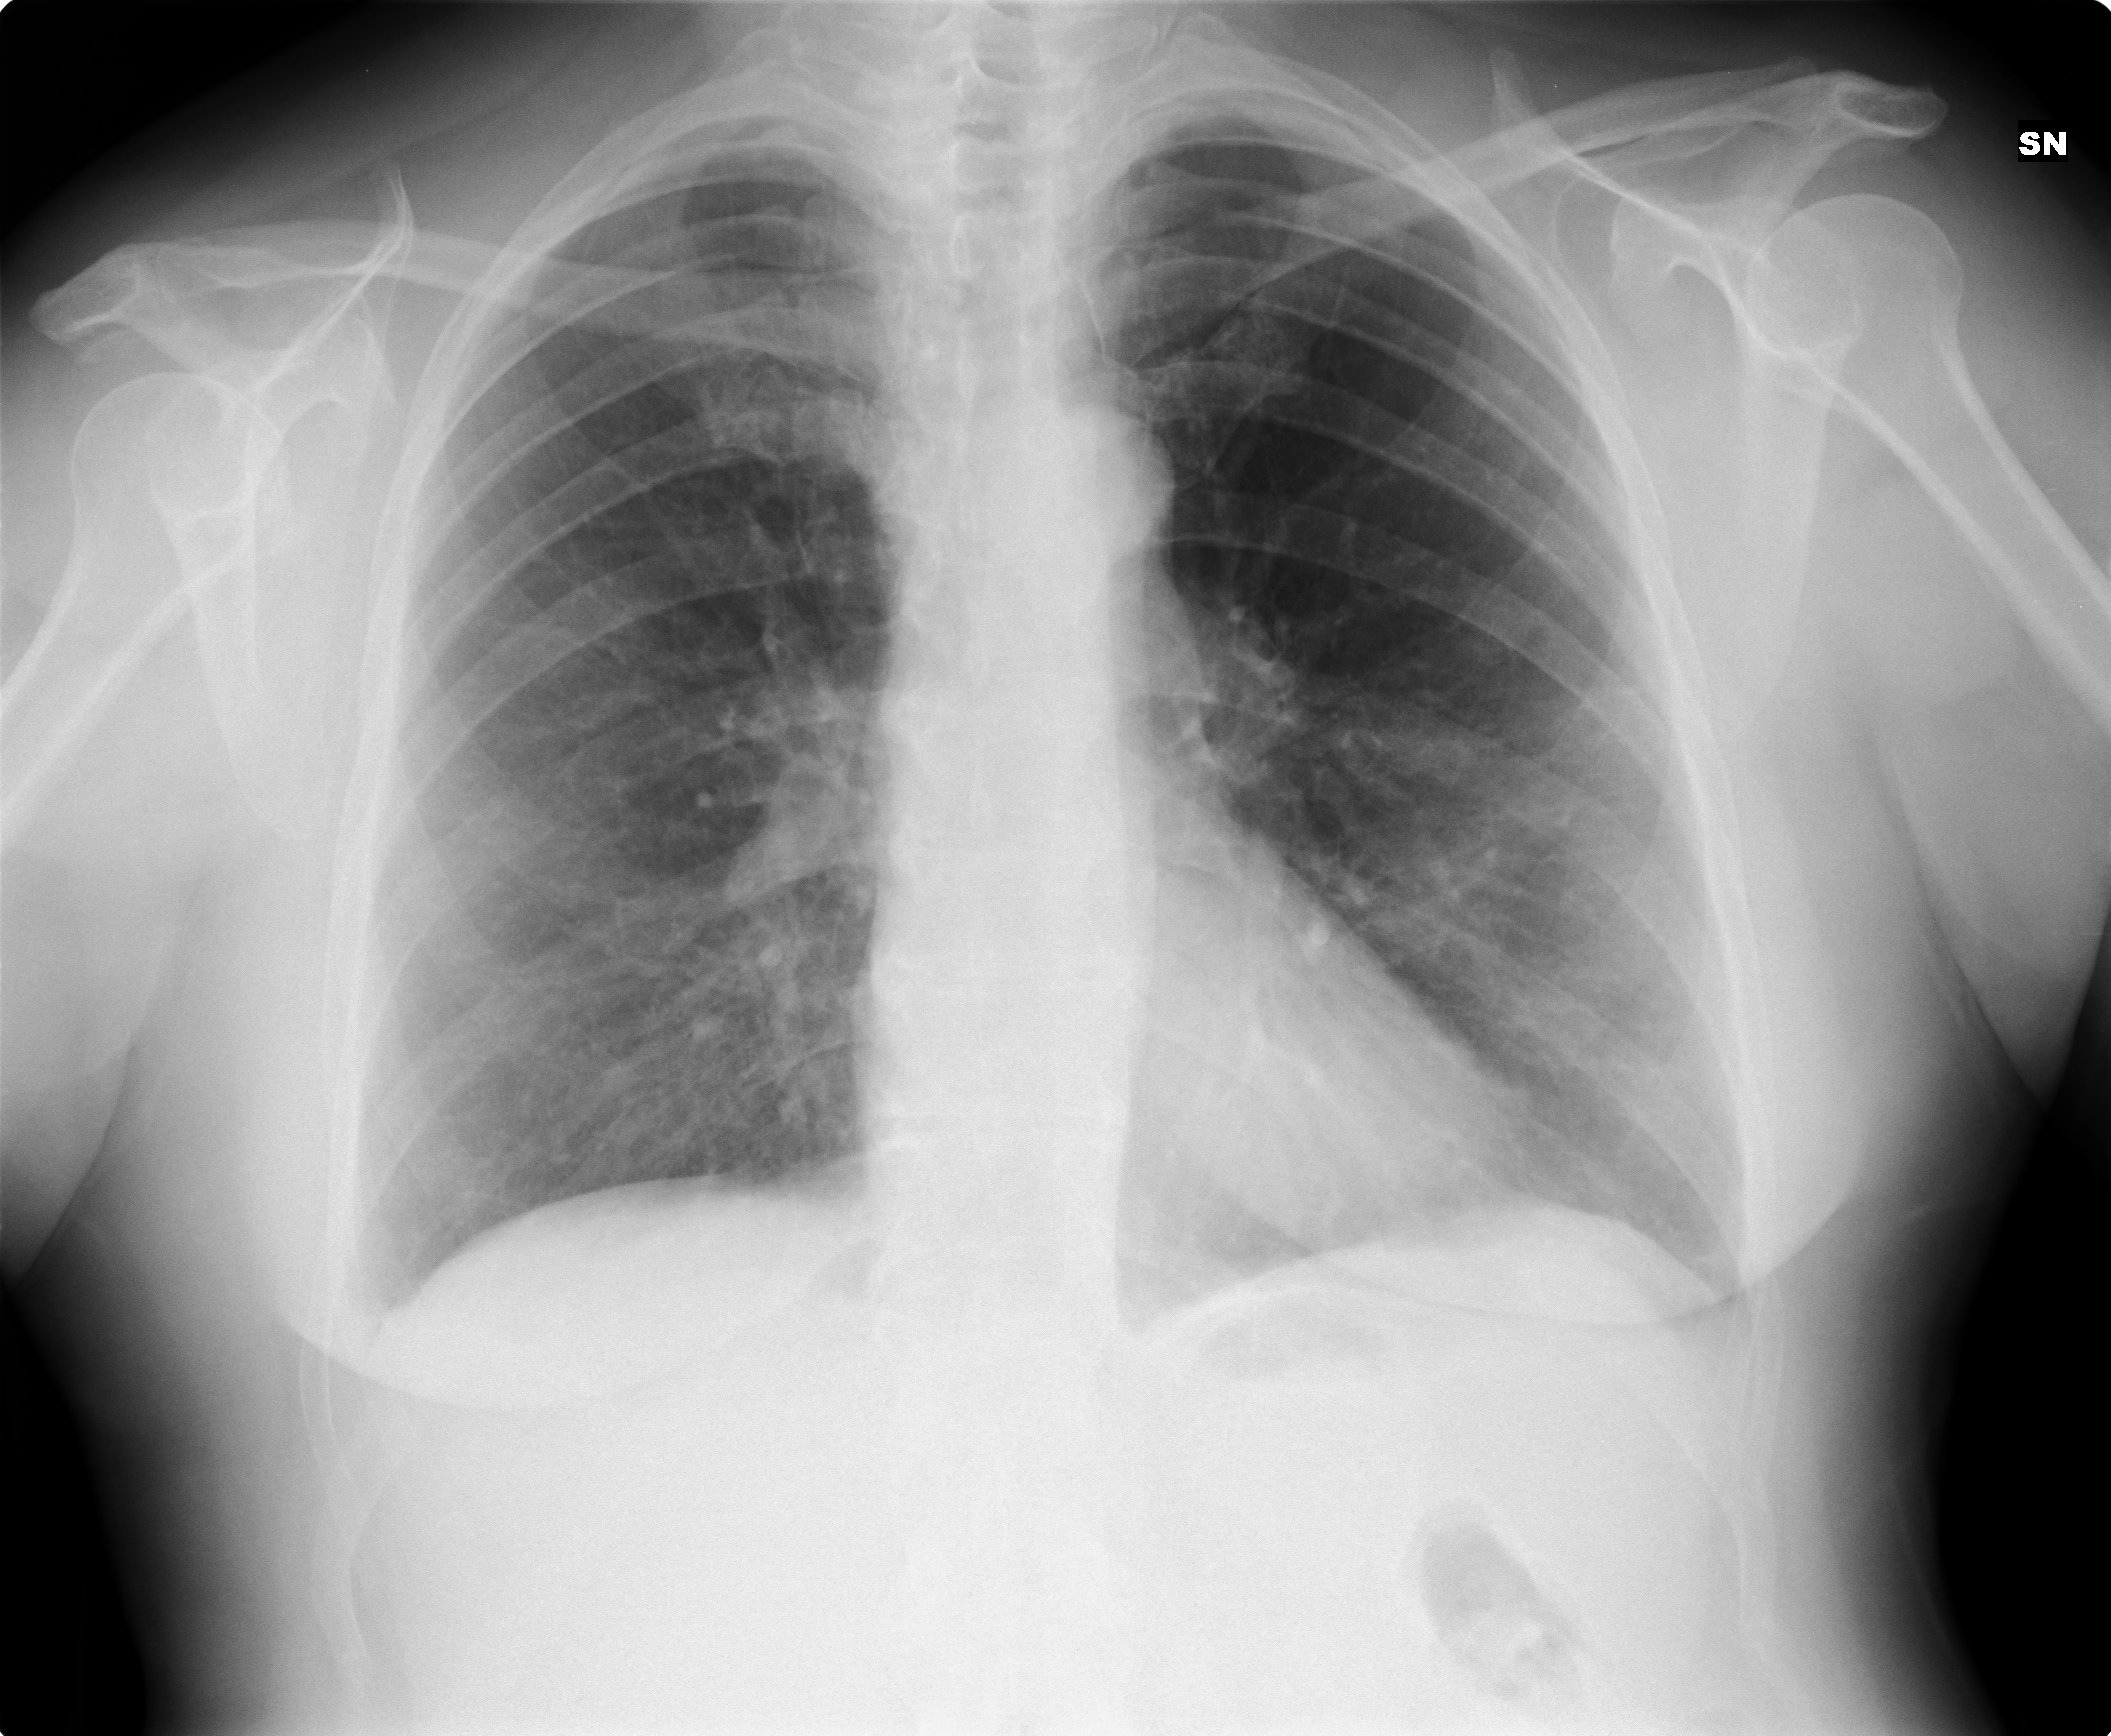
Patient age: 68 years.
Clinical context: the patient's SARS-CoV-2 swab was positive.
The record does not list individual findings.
Examination: CXR
Sex: female
Radiologist review: no apparent lung finding recorded